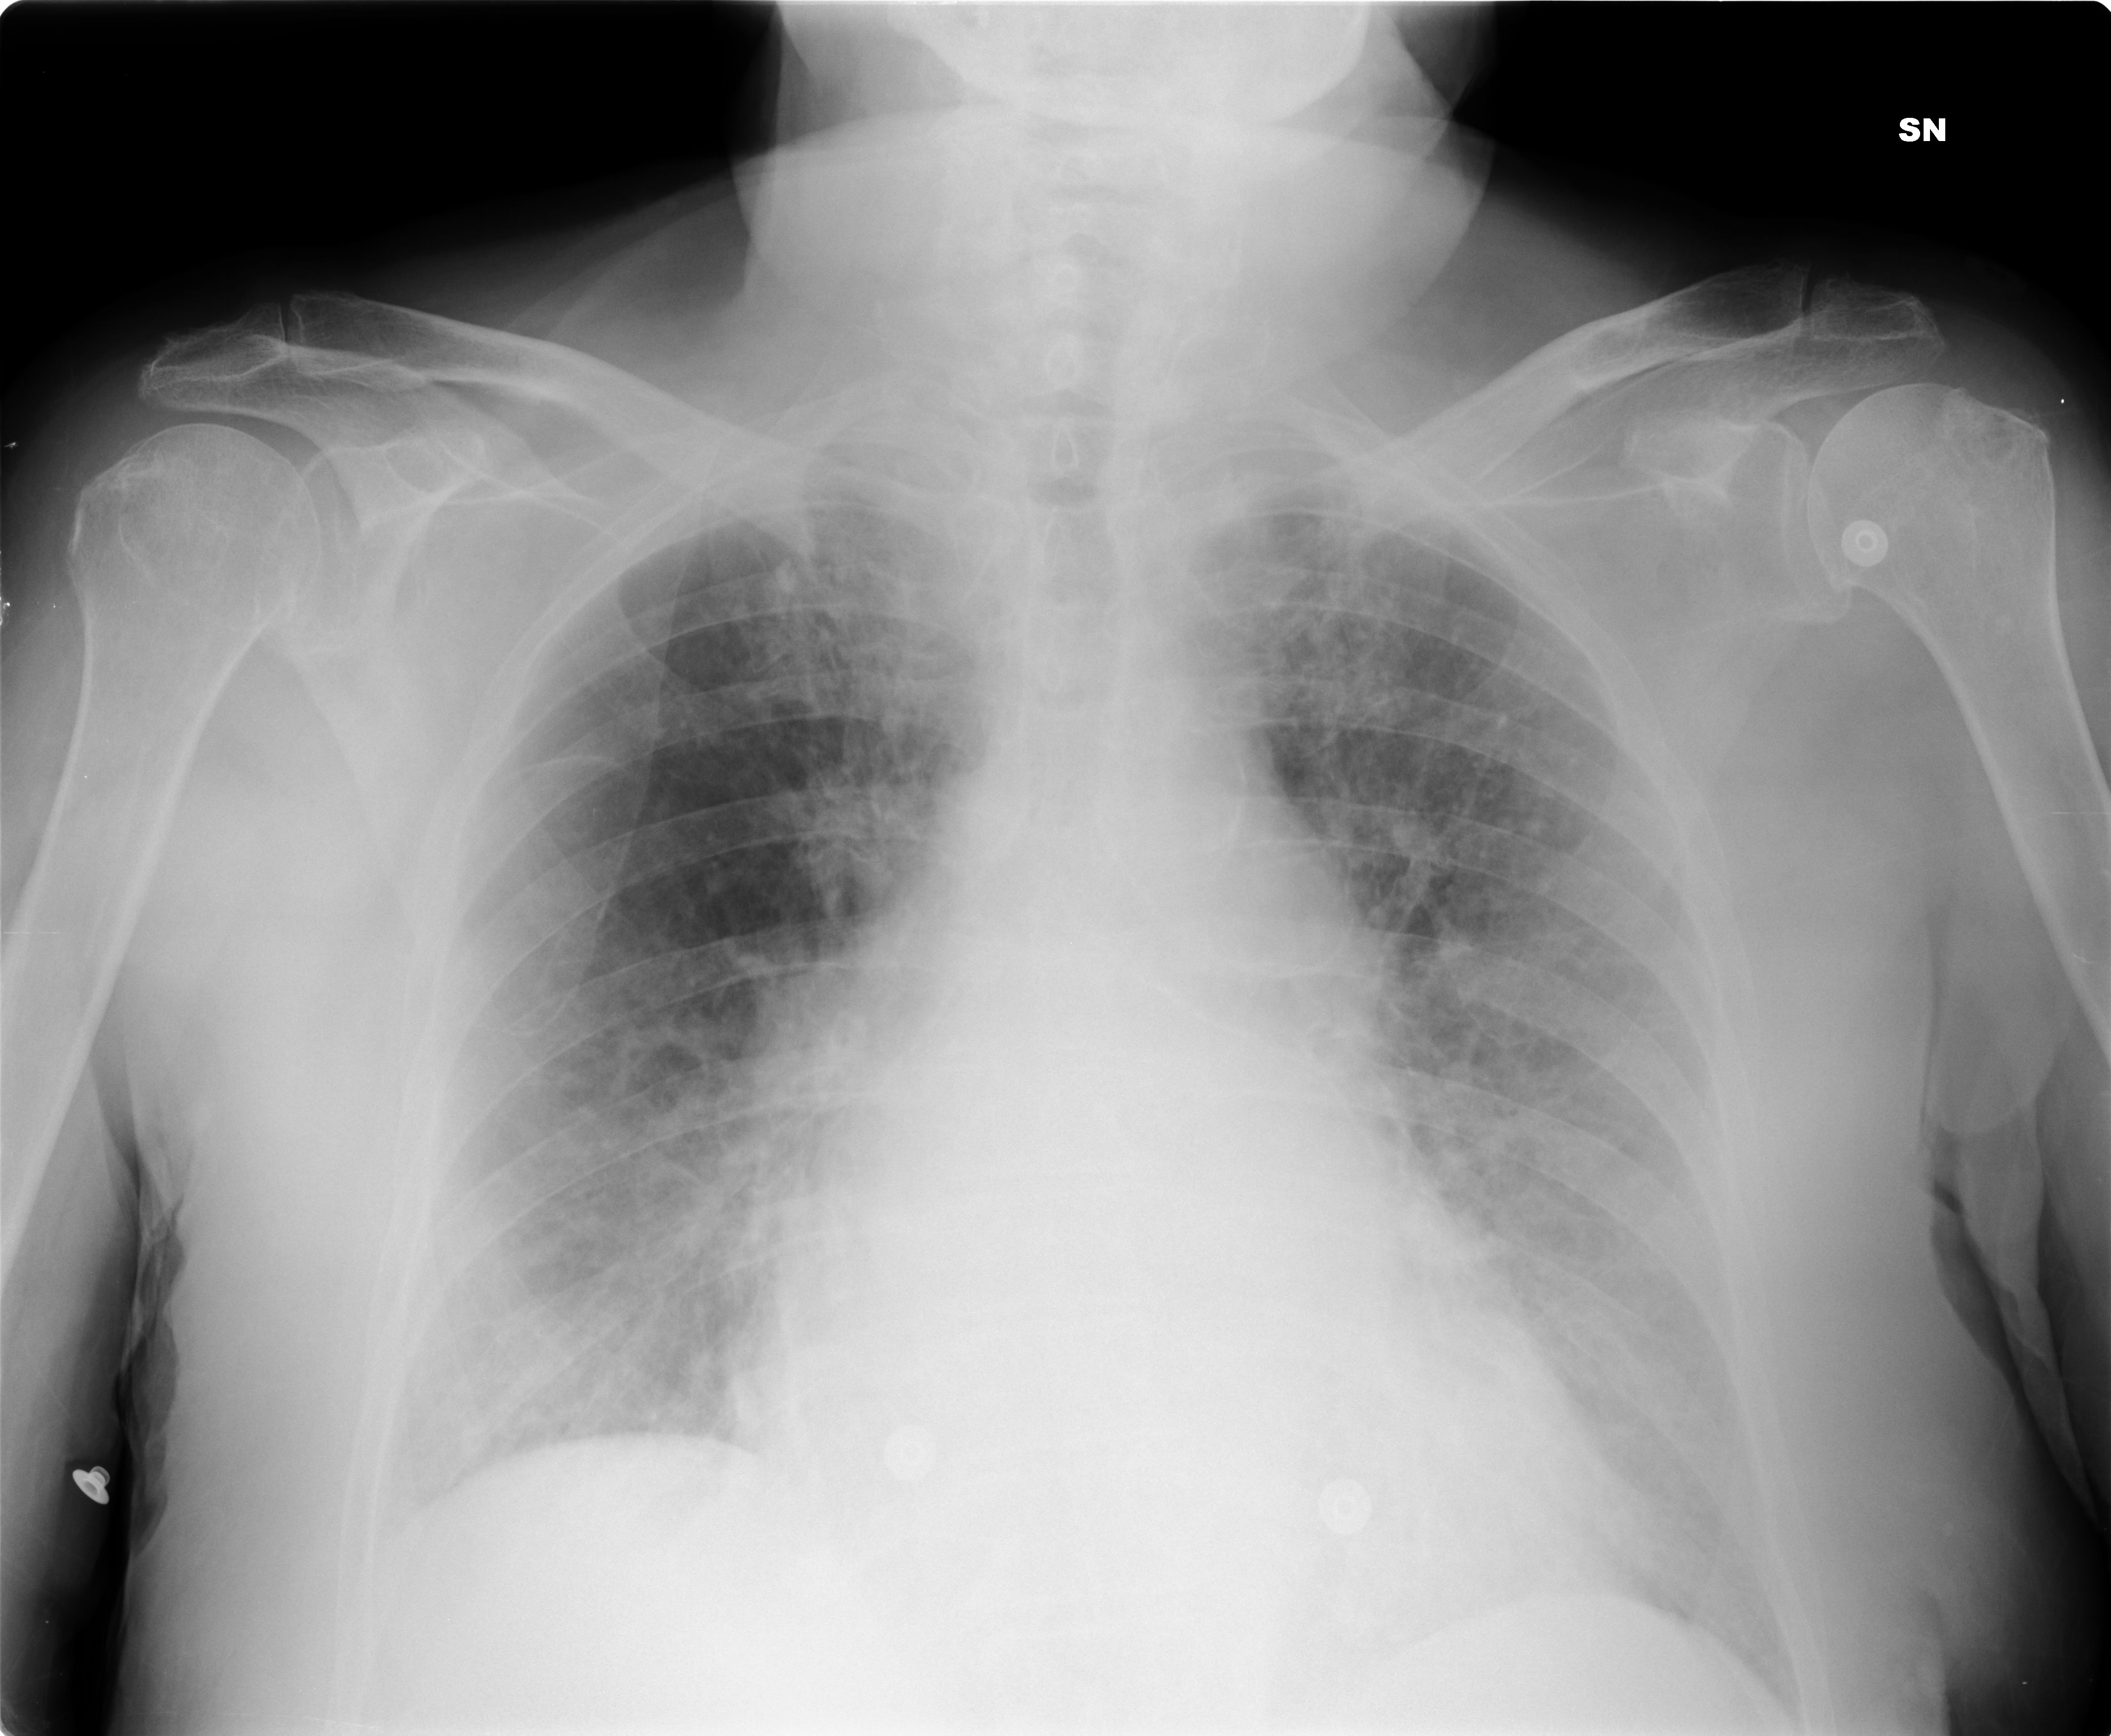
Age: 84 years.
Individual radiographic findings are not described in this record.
{"exam": "chest X-ray", "sex": "female", "covid19_swab": "negative (virus not detected)"}